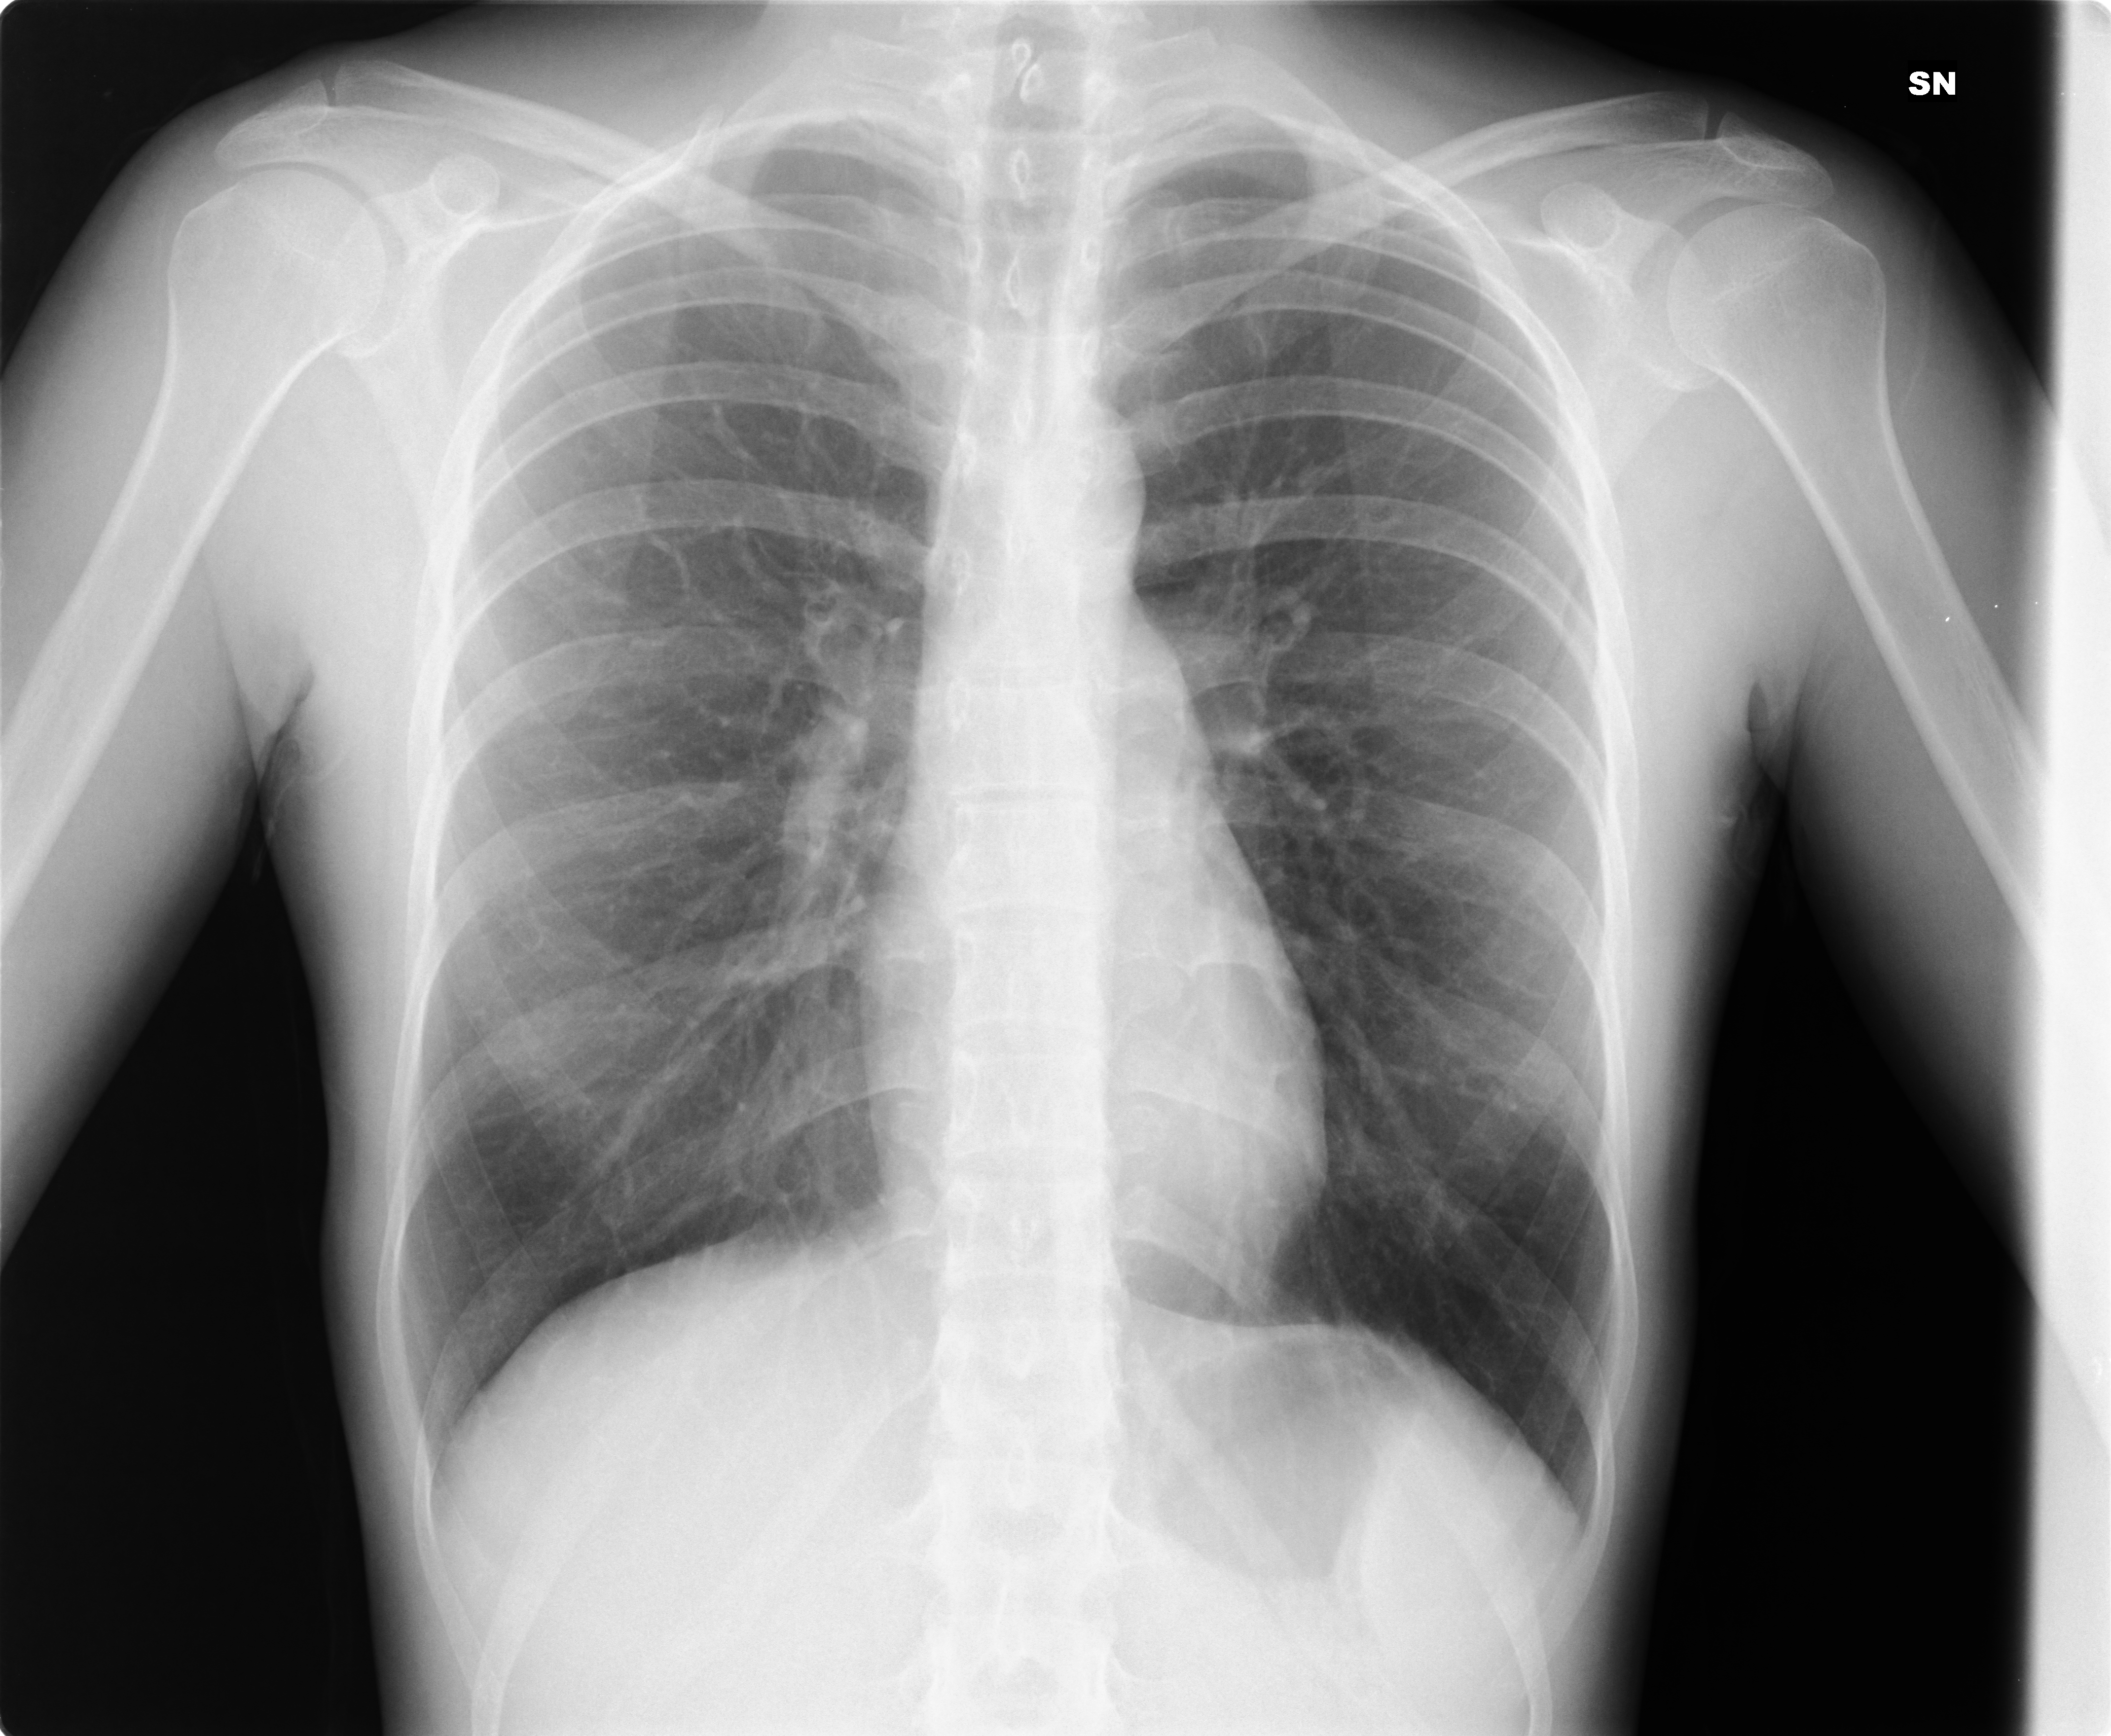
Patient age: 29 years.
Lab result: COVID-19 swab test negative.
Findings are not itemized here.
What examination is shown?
Chest X-ray (CXR).
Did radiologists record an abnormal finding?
No. The radiologists saw no apparent lung abnormality.